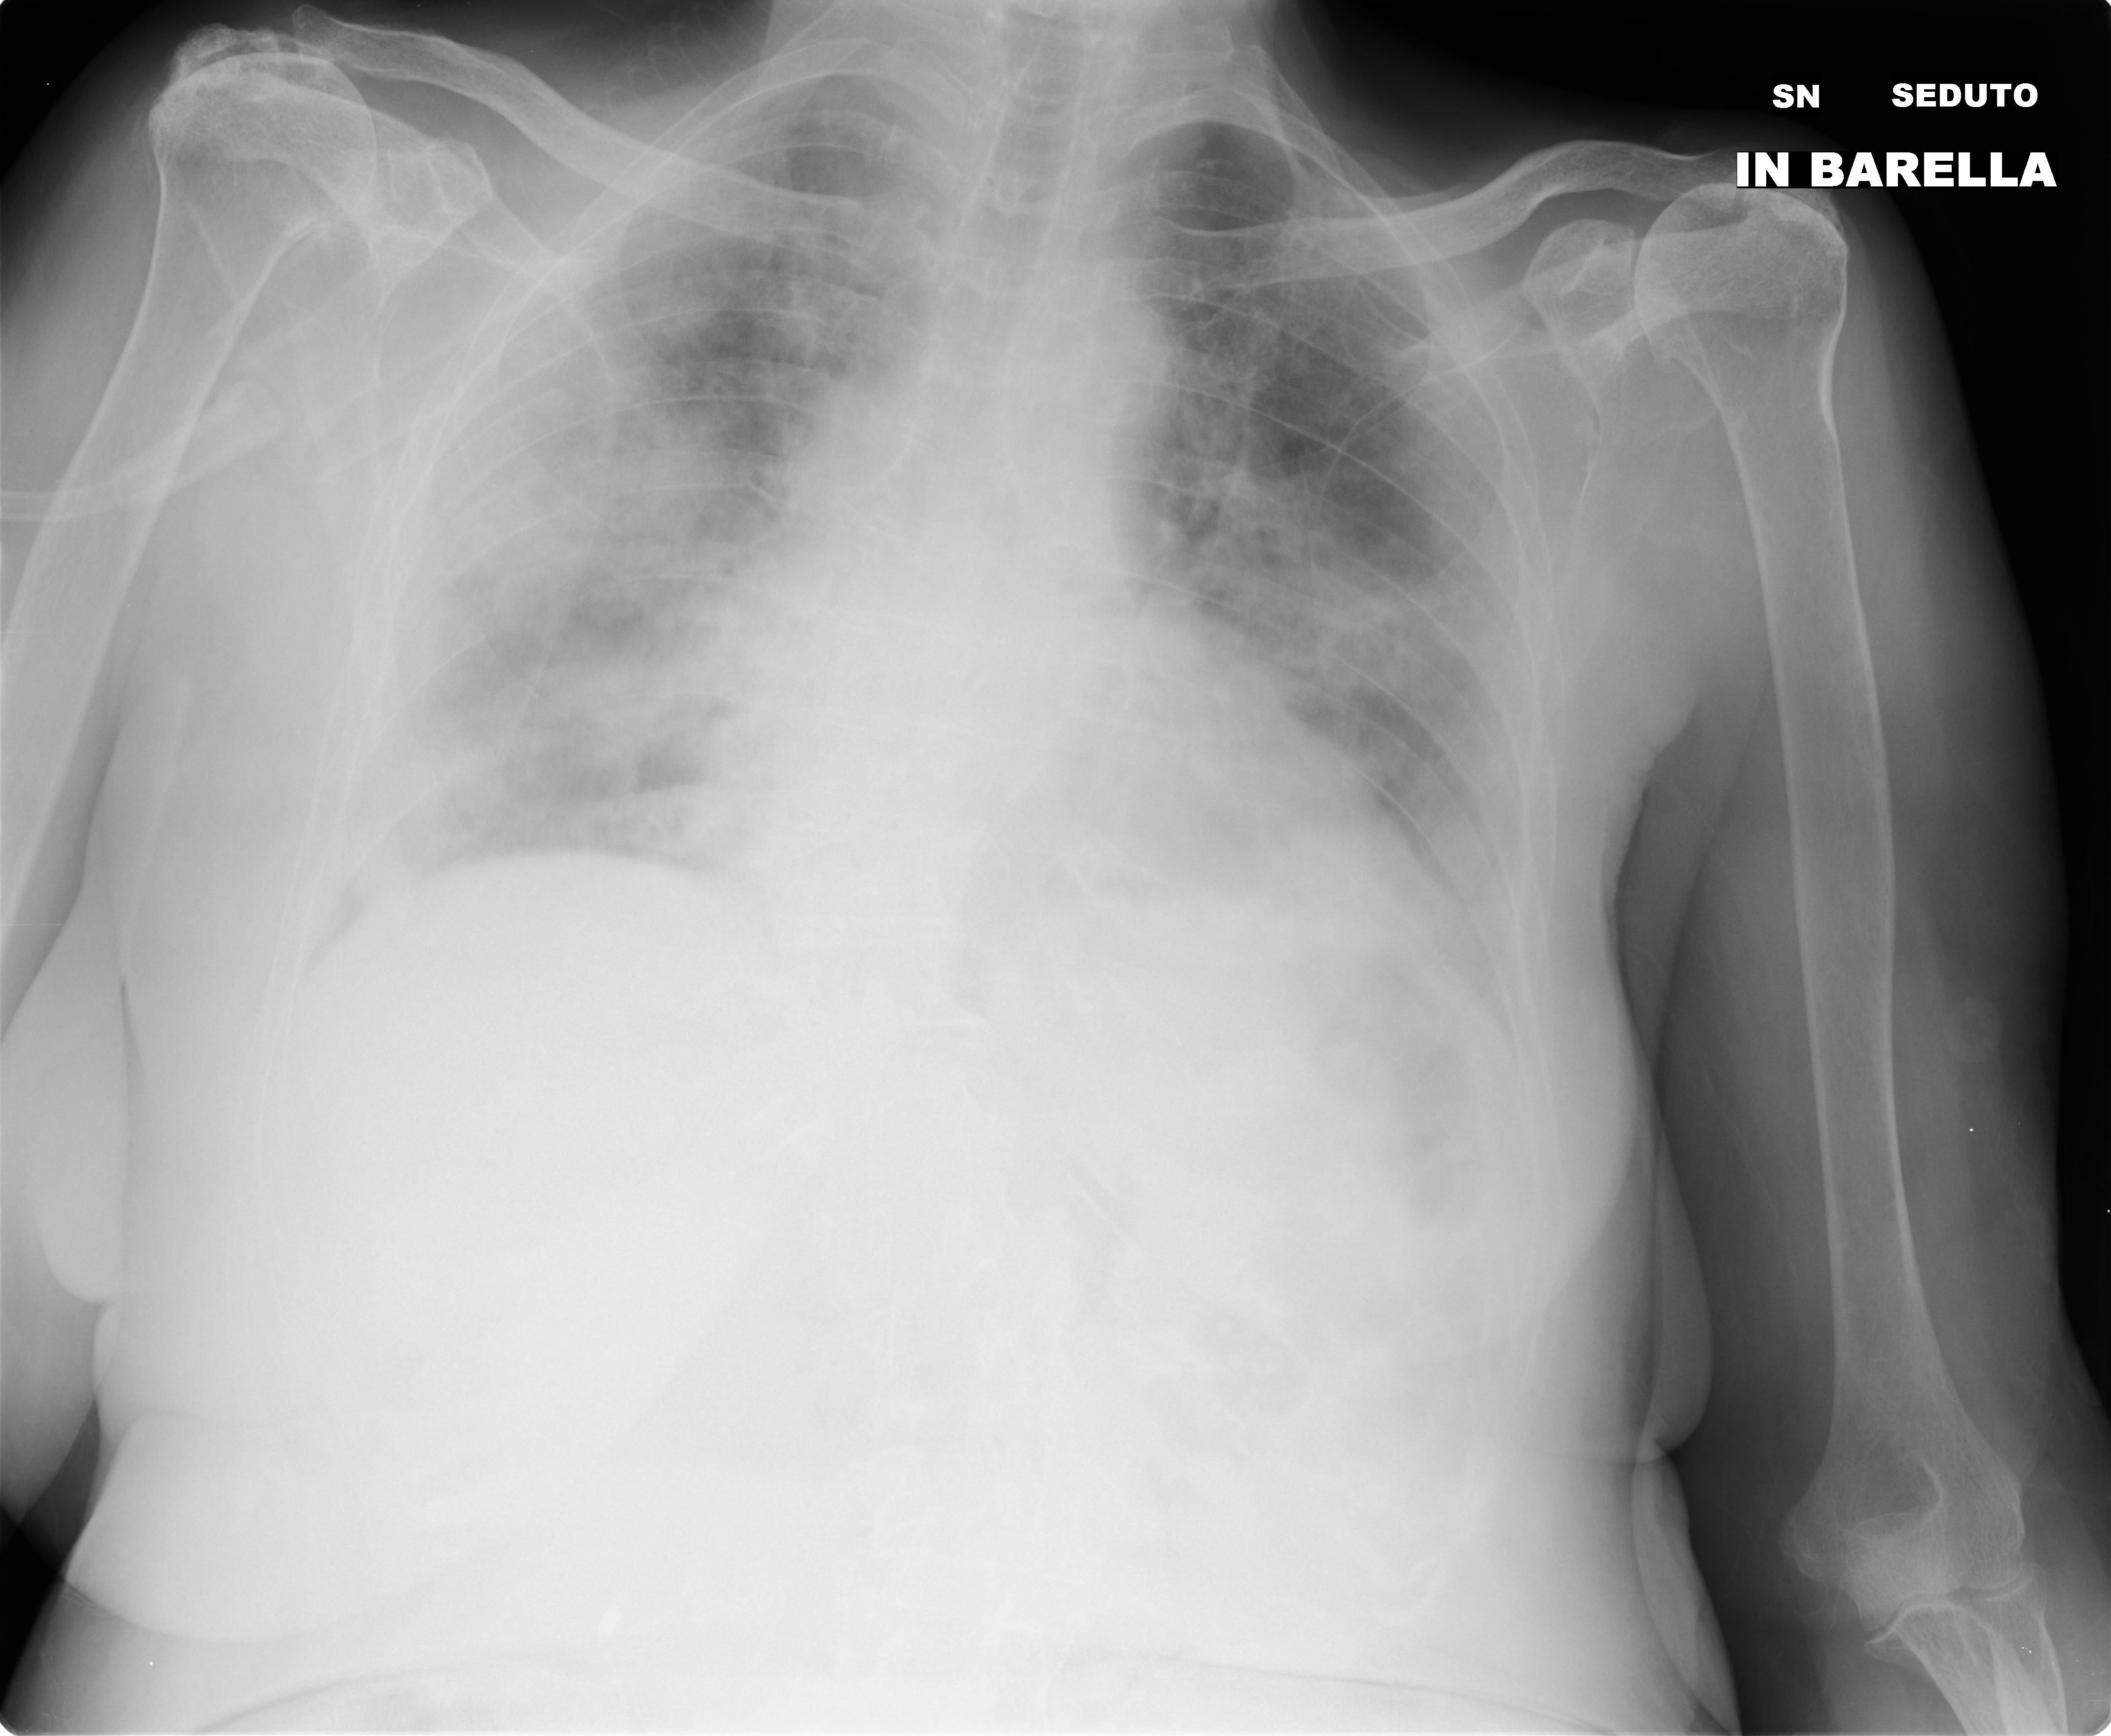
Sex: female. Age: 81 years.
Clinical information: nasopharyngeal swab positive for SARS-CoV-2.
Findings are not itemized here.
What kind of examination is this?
This is a radiograph of the chest.
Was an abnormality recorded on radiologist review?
Yes. A radiological abnormality was recorded on review by radiologists.